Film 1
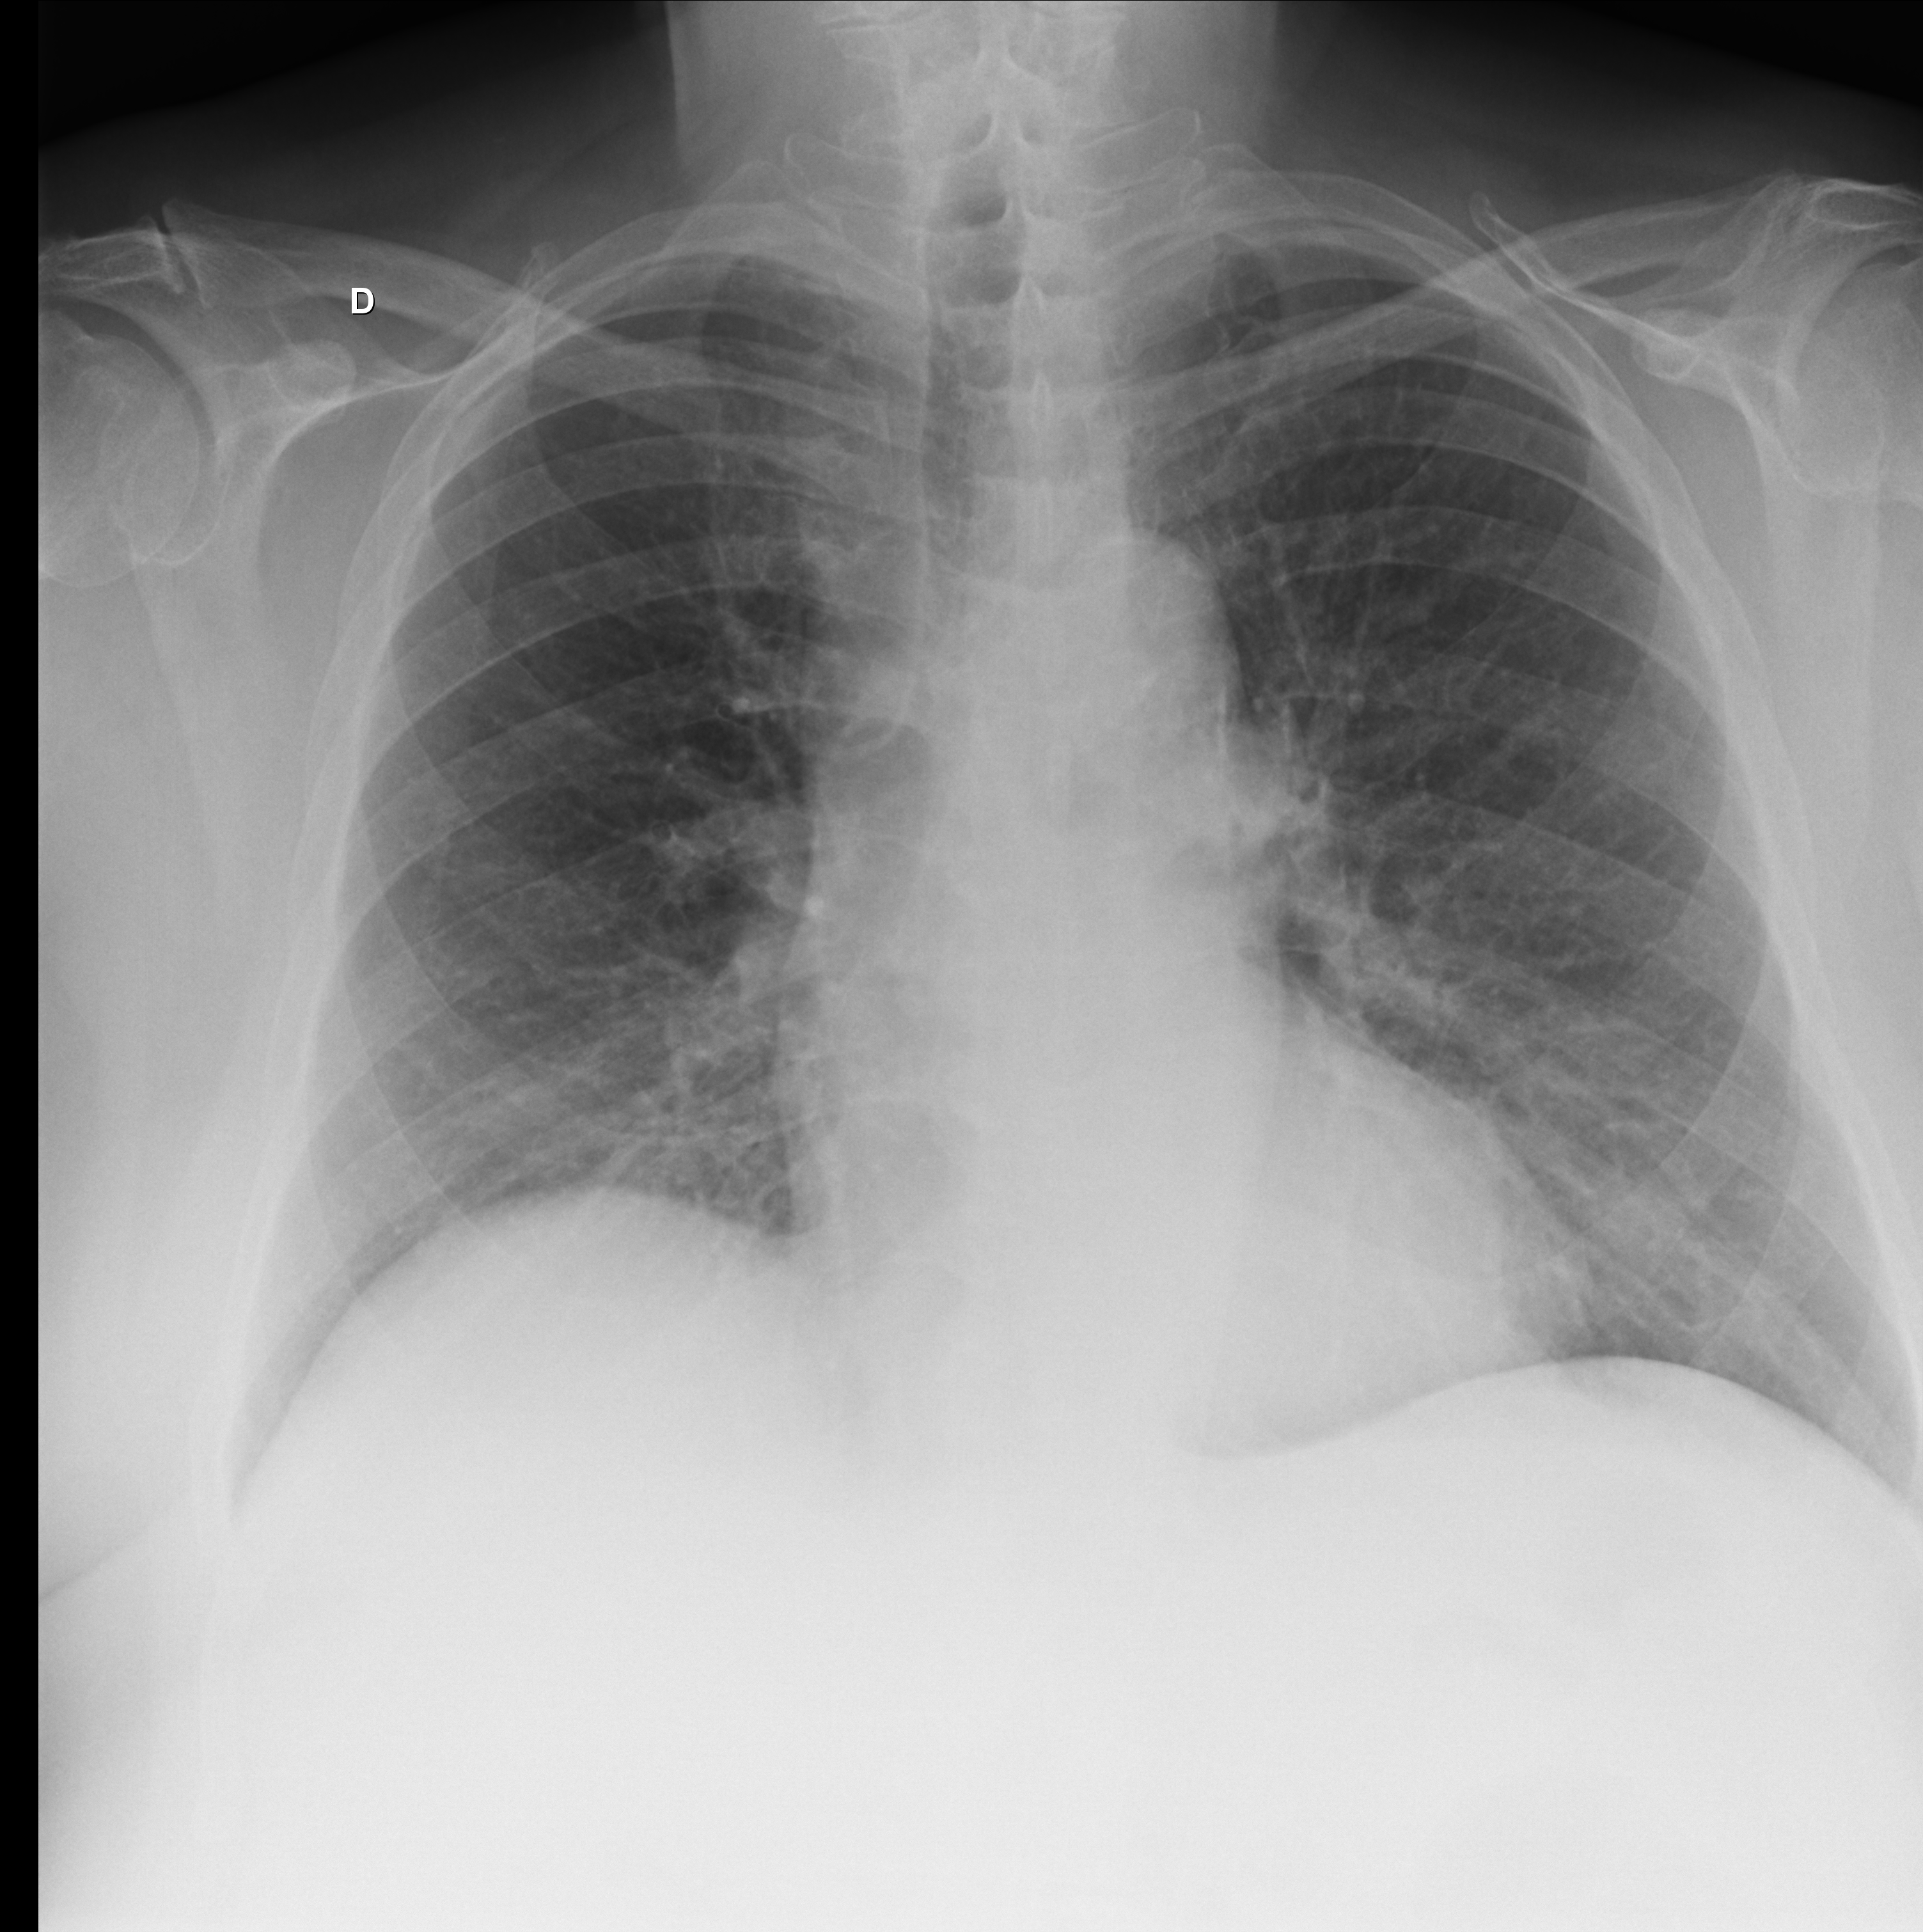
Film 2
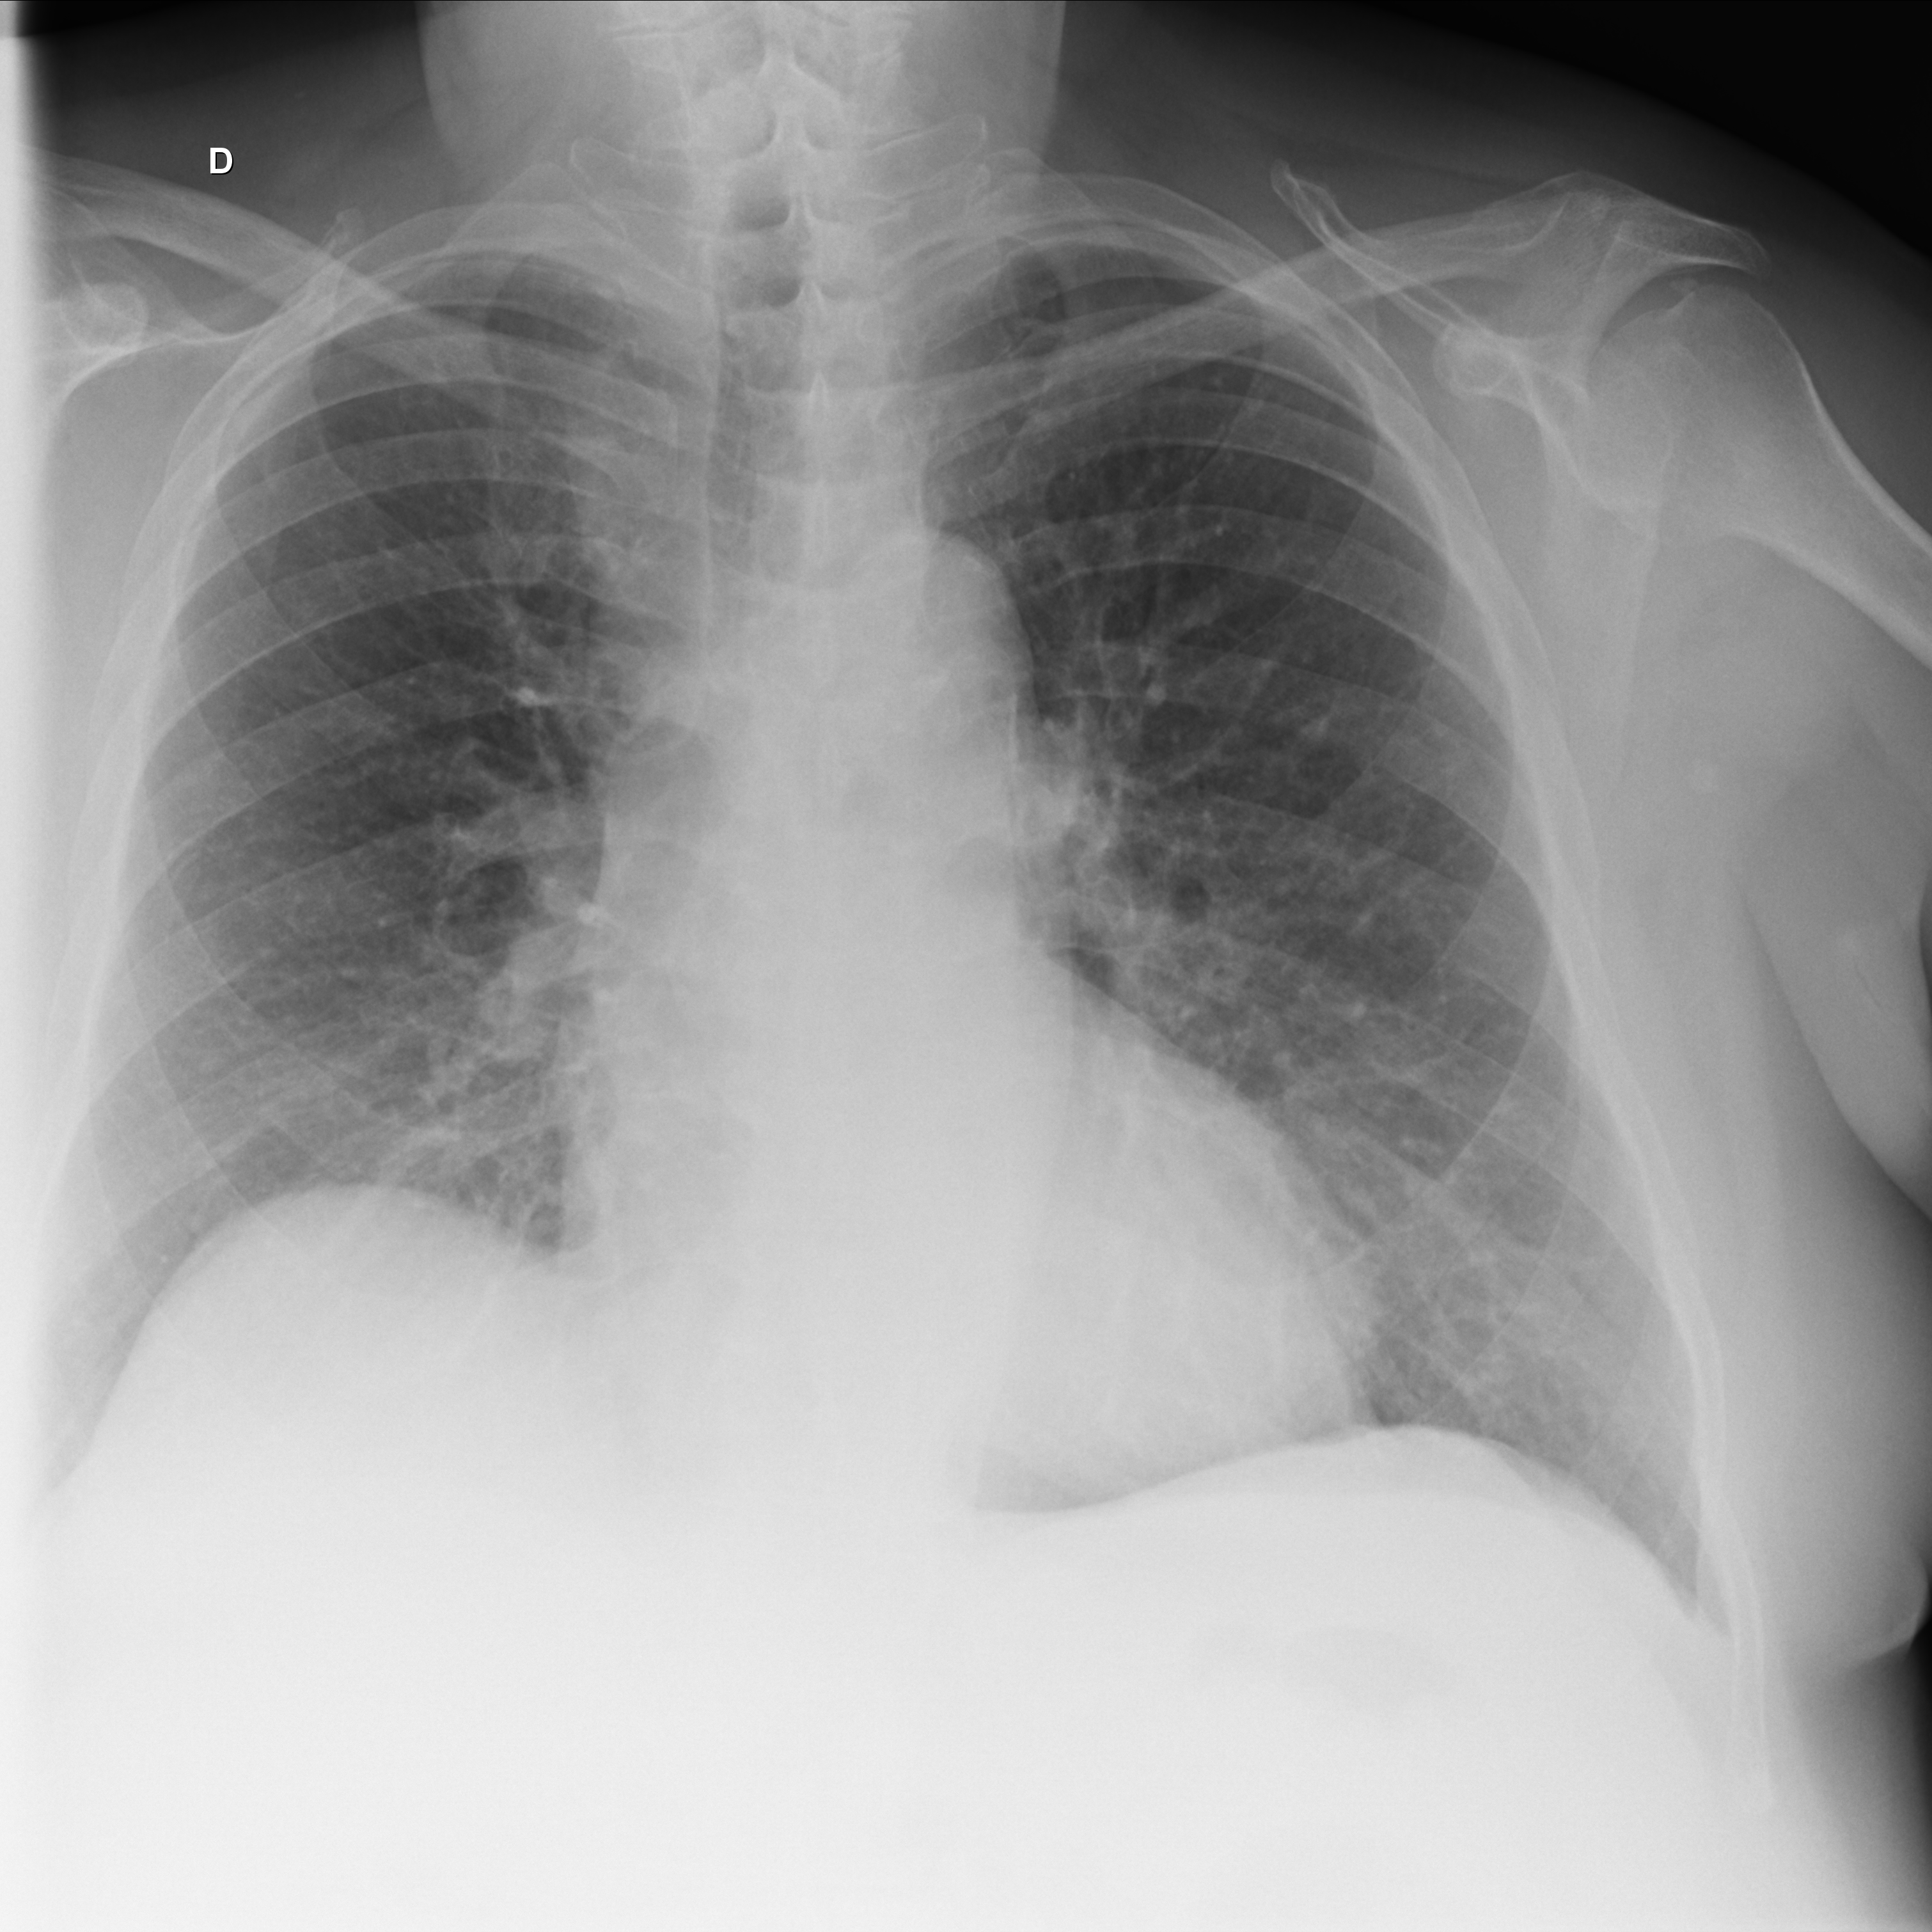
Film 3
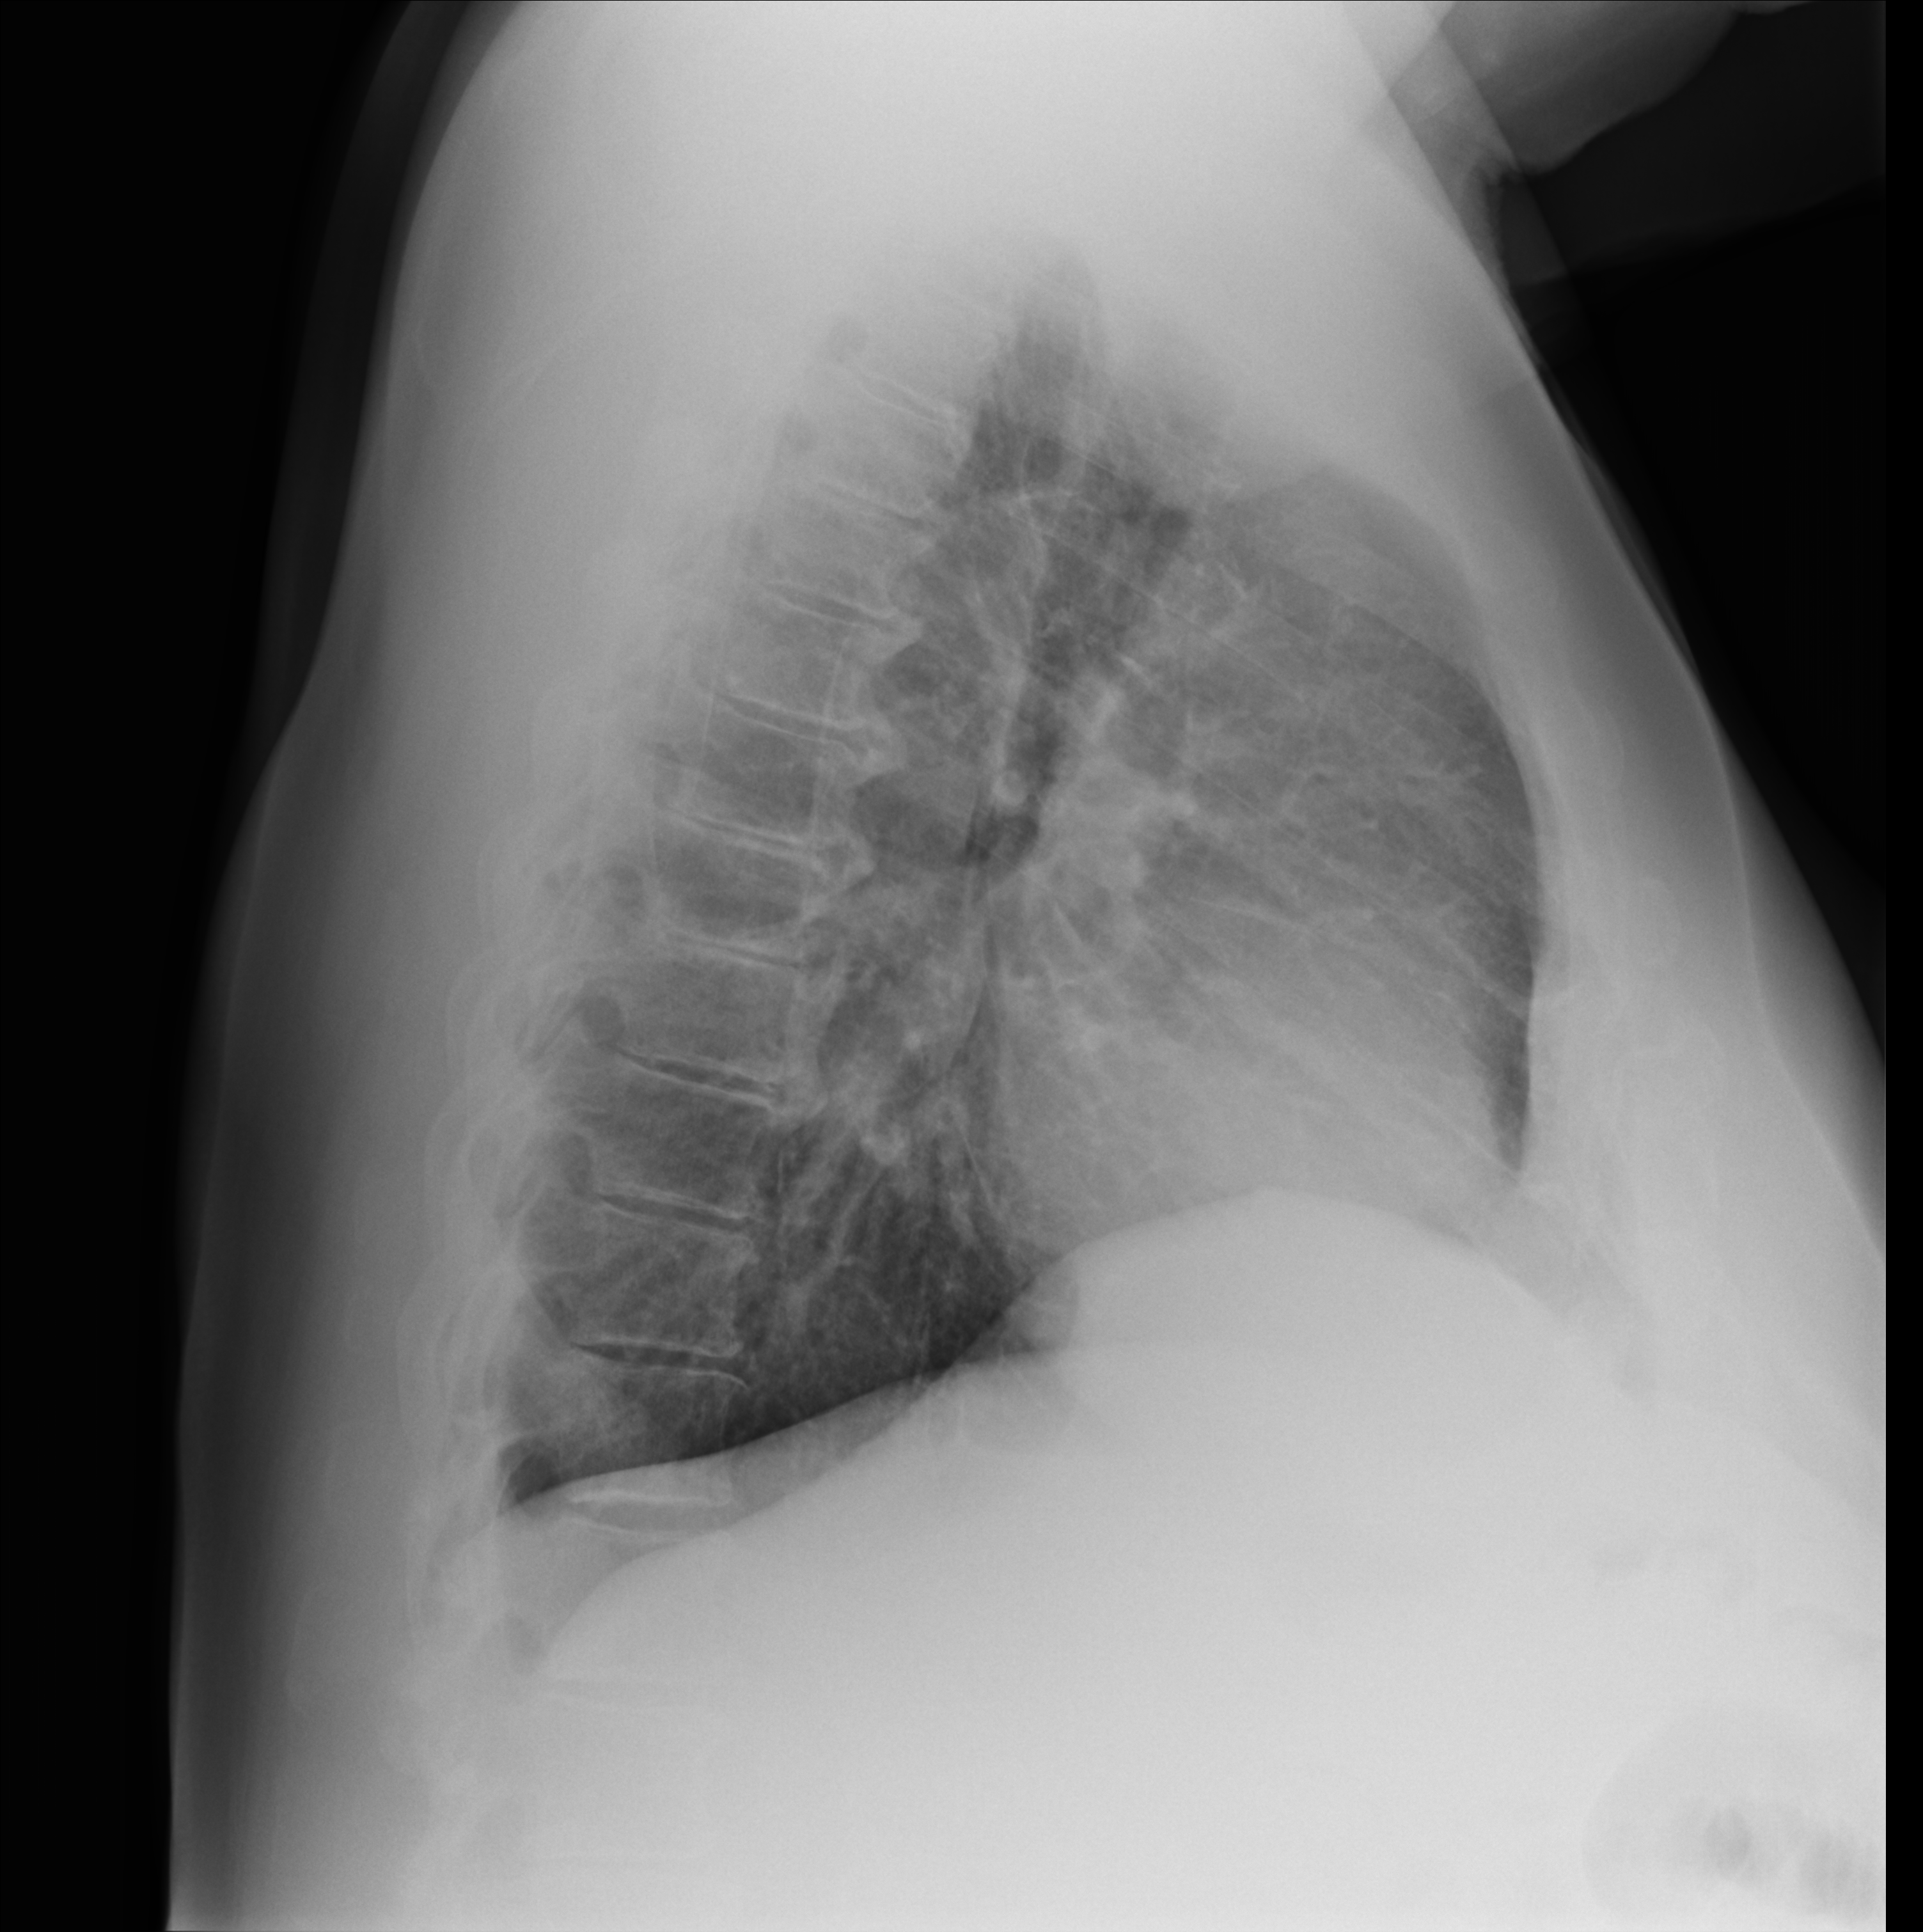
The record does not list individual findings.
Chest X-ray, three images: PA (Film 1), PA (Film 2), lateral (Film 3).
The nasopharyngeal swab was negative for SARS-CoV-2.
The examination was classed as showing no apparent lung pathology.